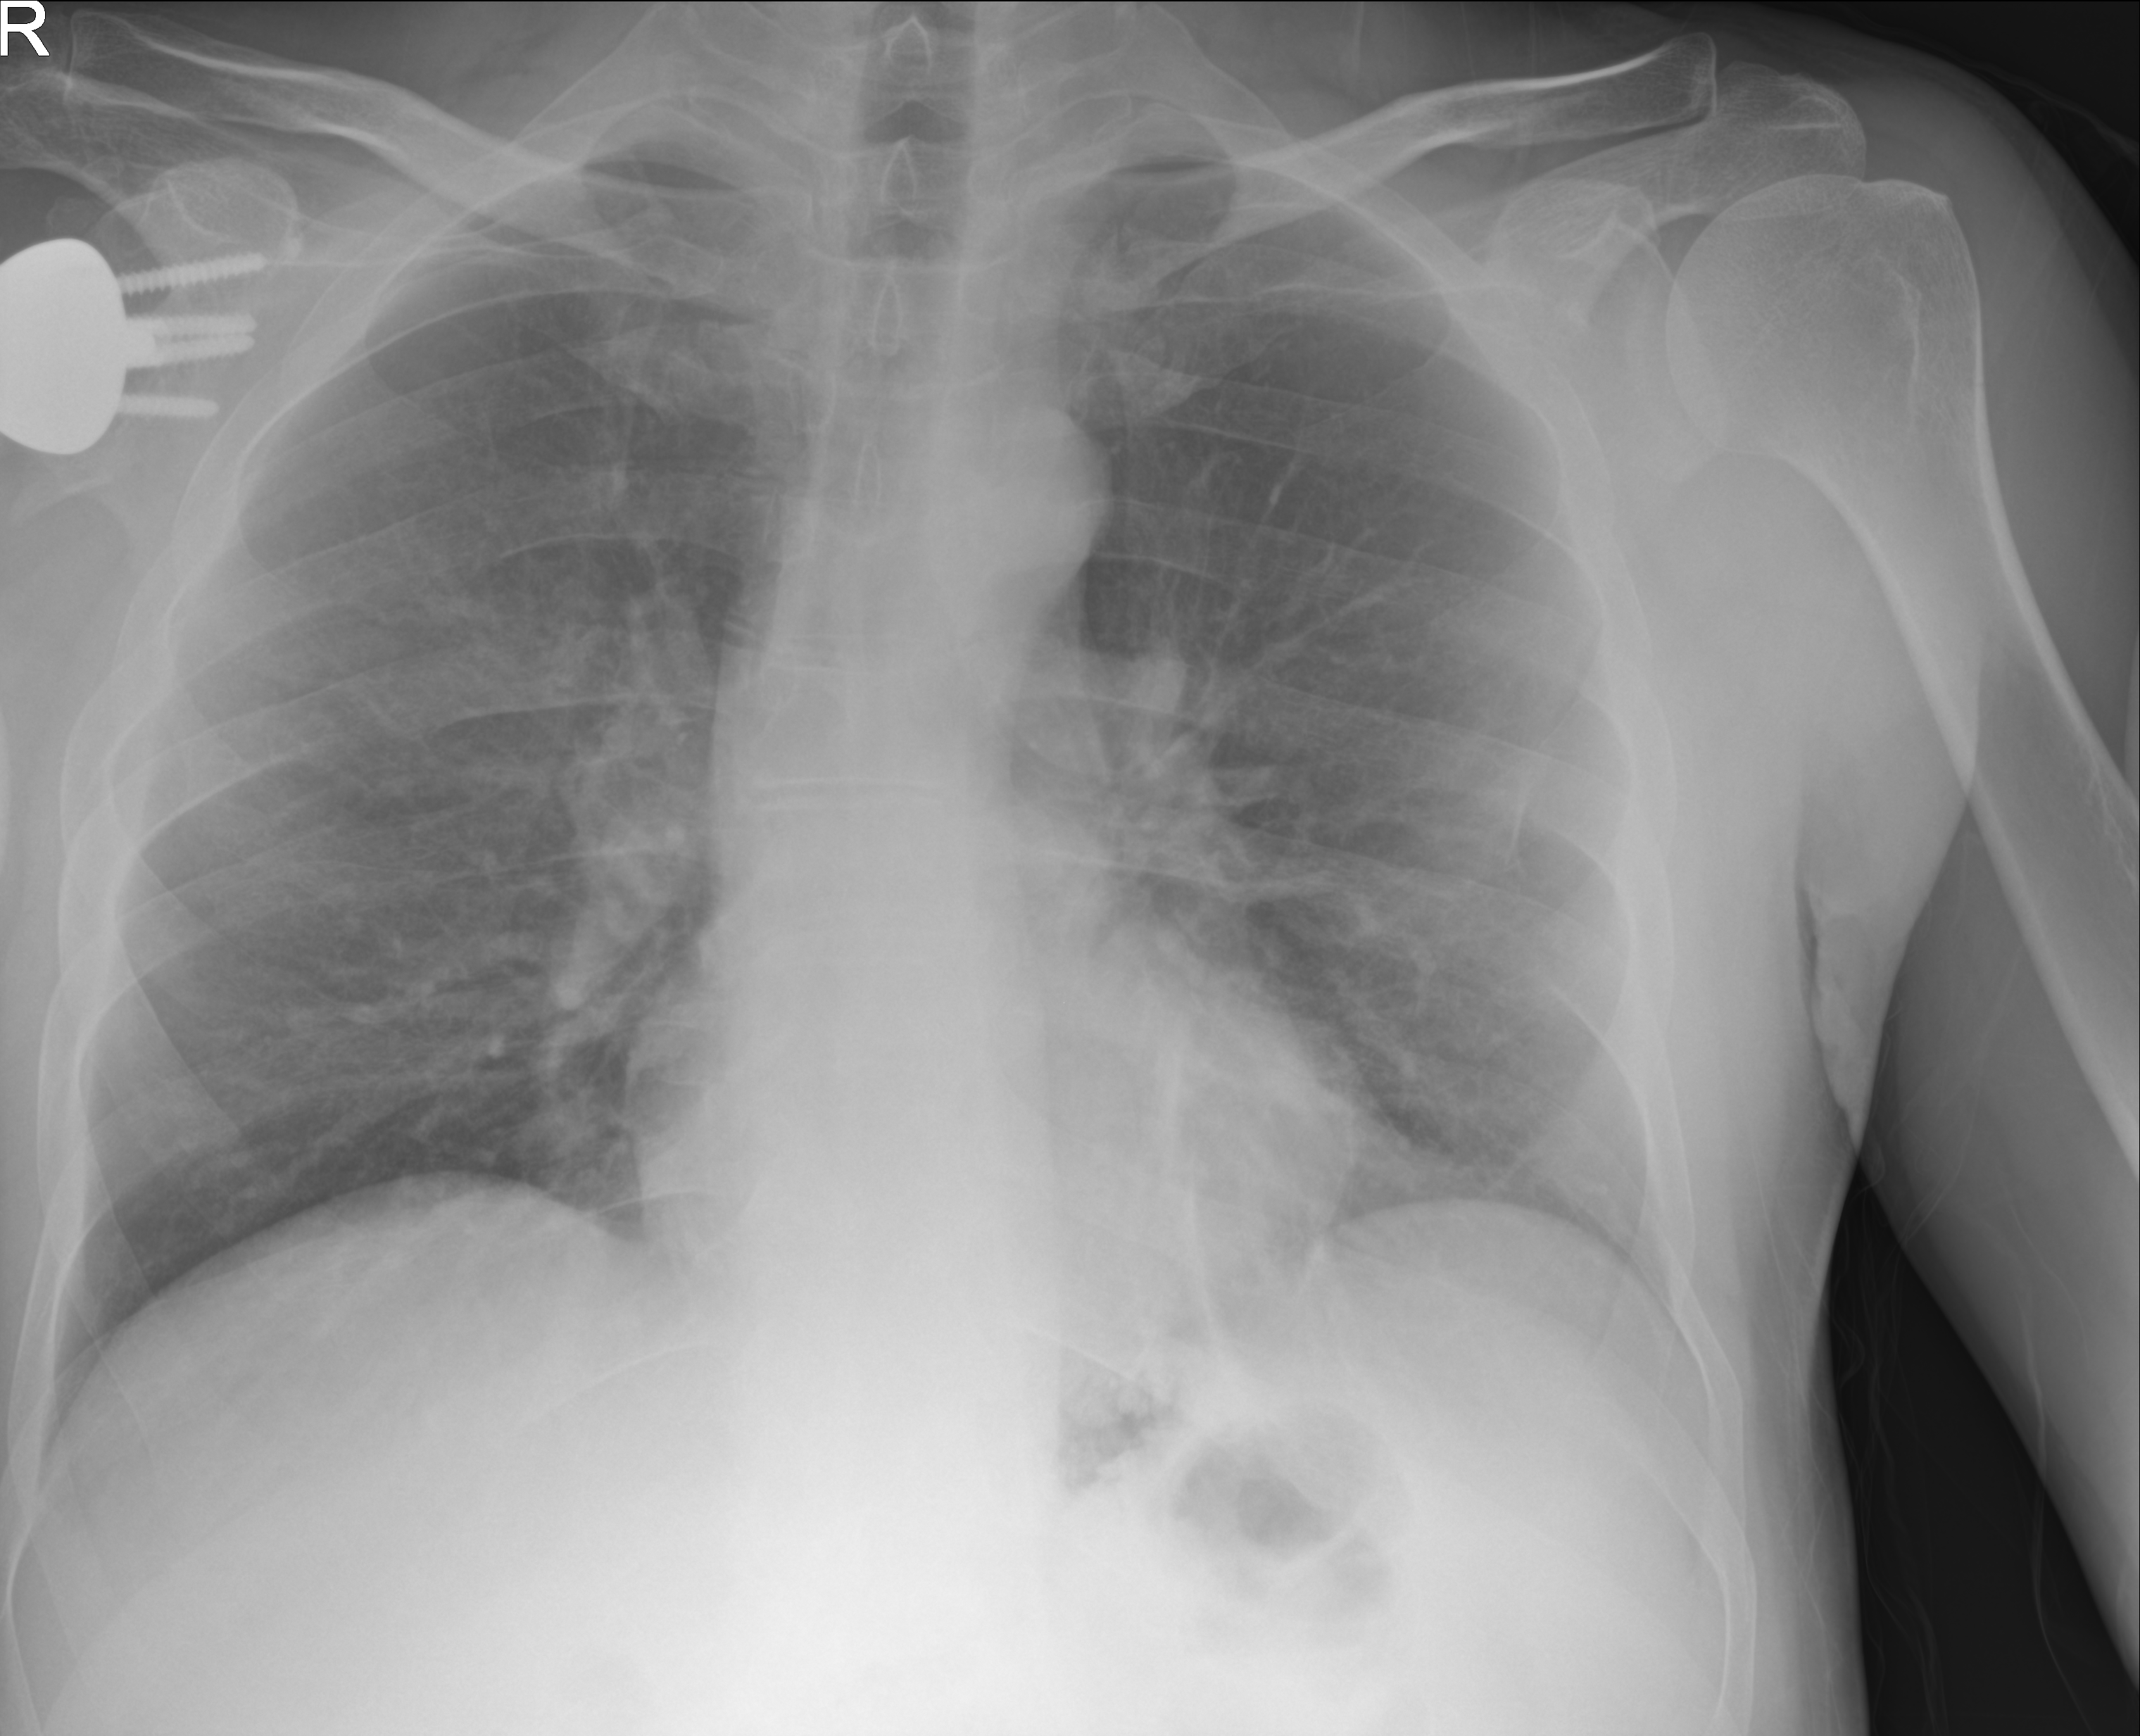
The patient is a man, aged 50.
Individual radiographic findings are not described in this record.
Chest X-ray, AP (anteroposterior) projection.
The nasopharyngeal swab was positive for SARS-CoV-2.